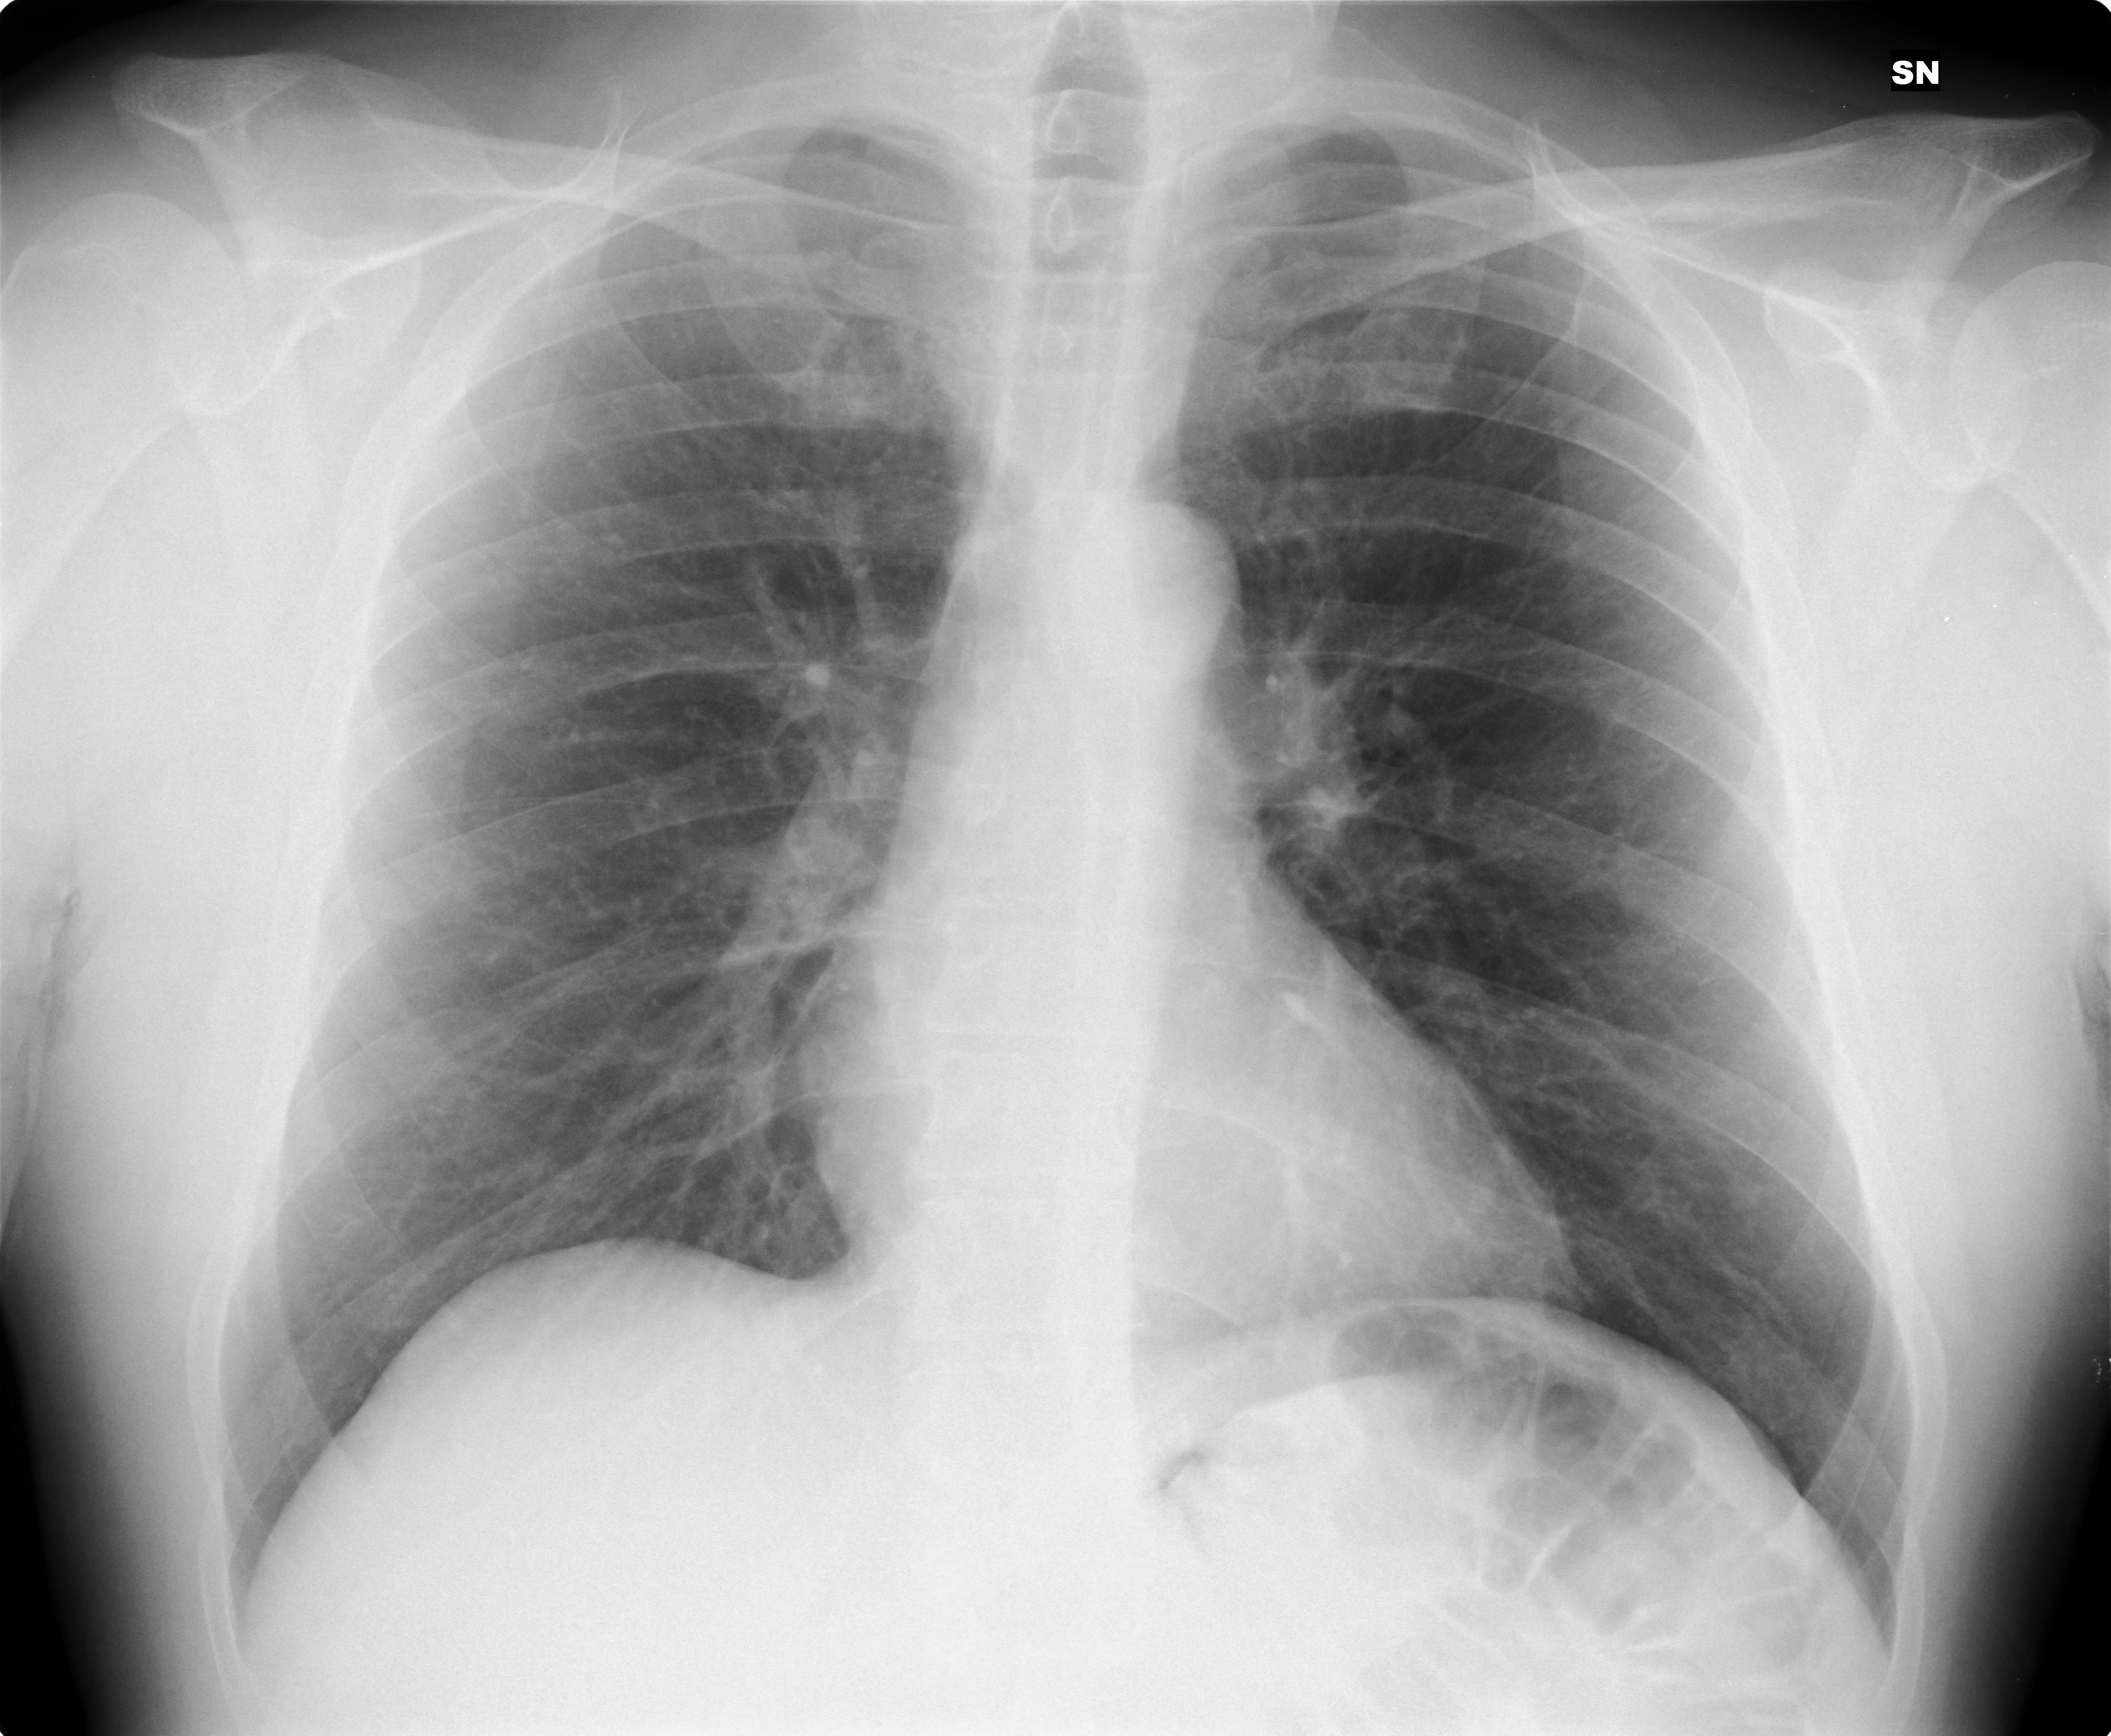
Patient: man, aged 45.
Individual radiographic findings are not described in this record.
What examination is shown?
Chest radiograph.
The nasopharyngeal swab was negative for SARS-CoV-2.
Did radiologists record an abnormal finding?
No. On radiologist review, no apparent lung pathology was seen.